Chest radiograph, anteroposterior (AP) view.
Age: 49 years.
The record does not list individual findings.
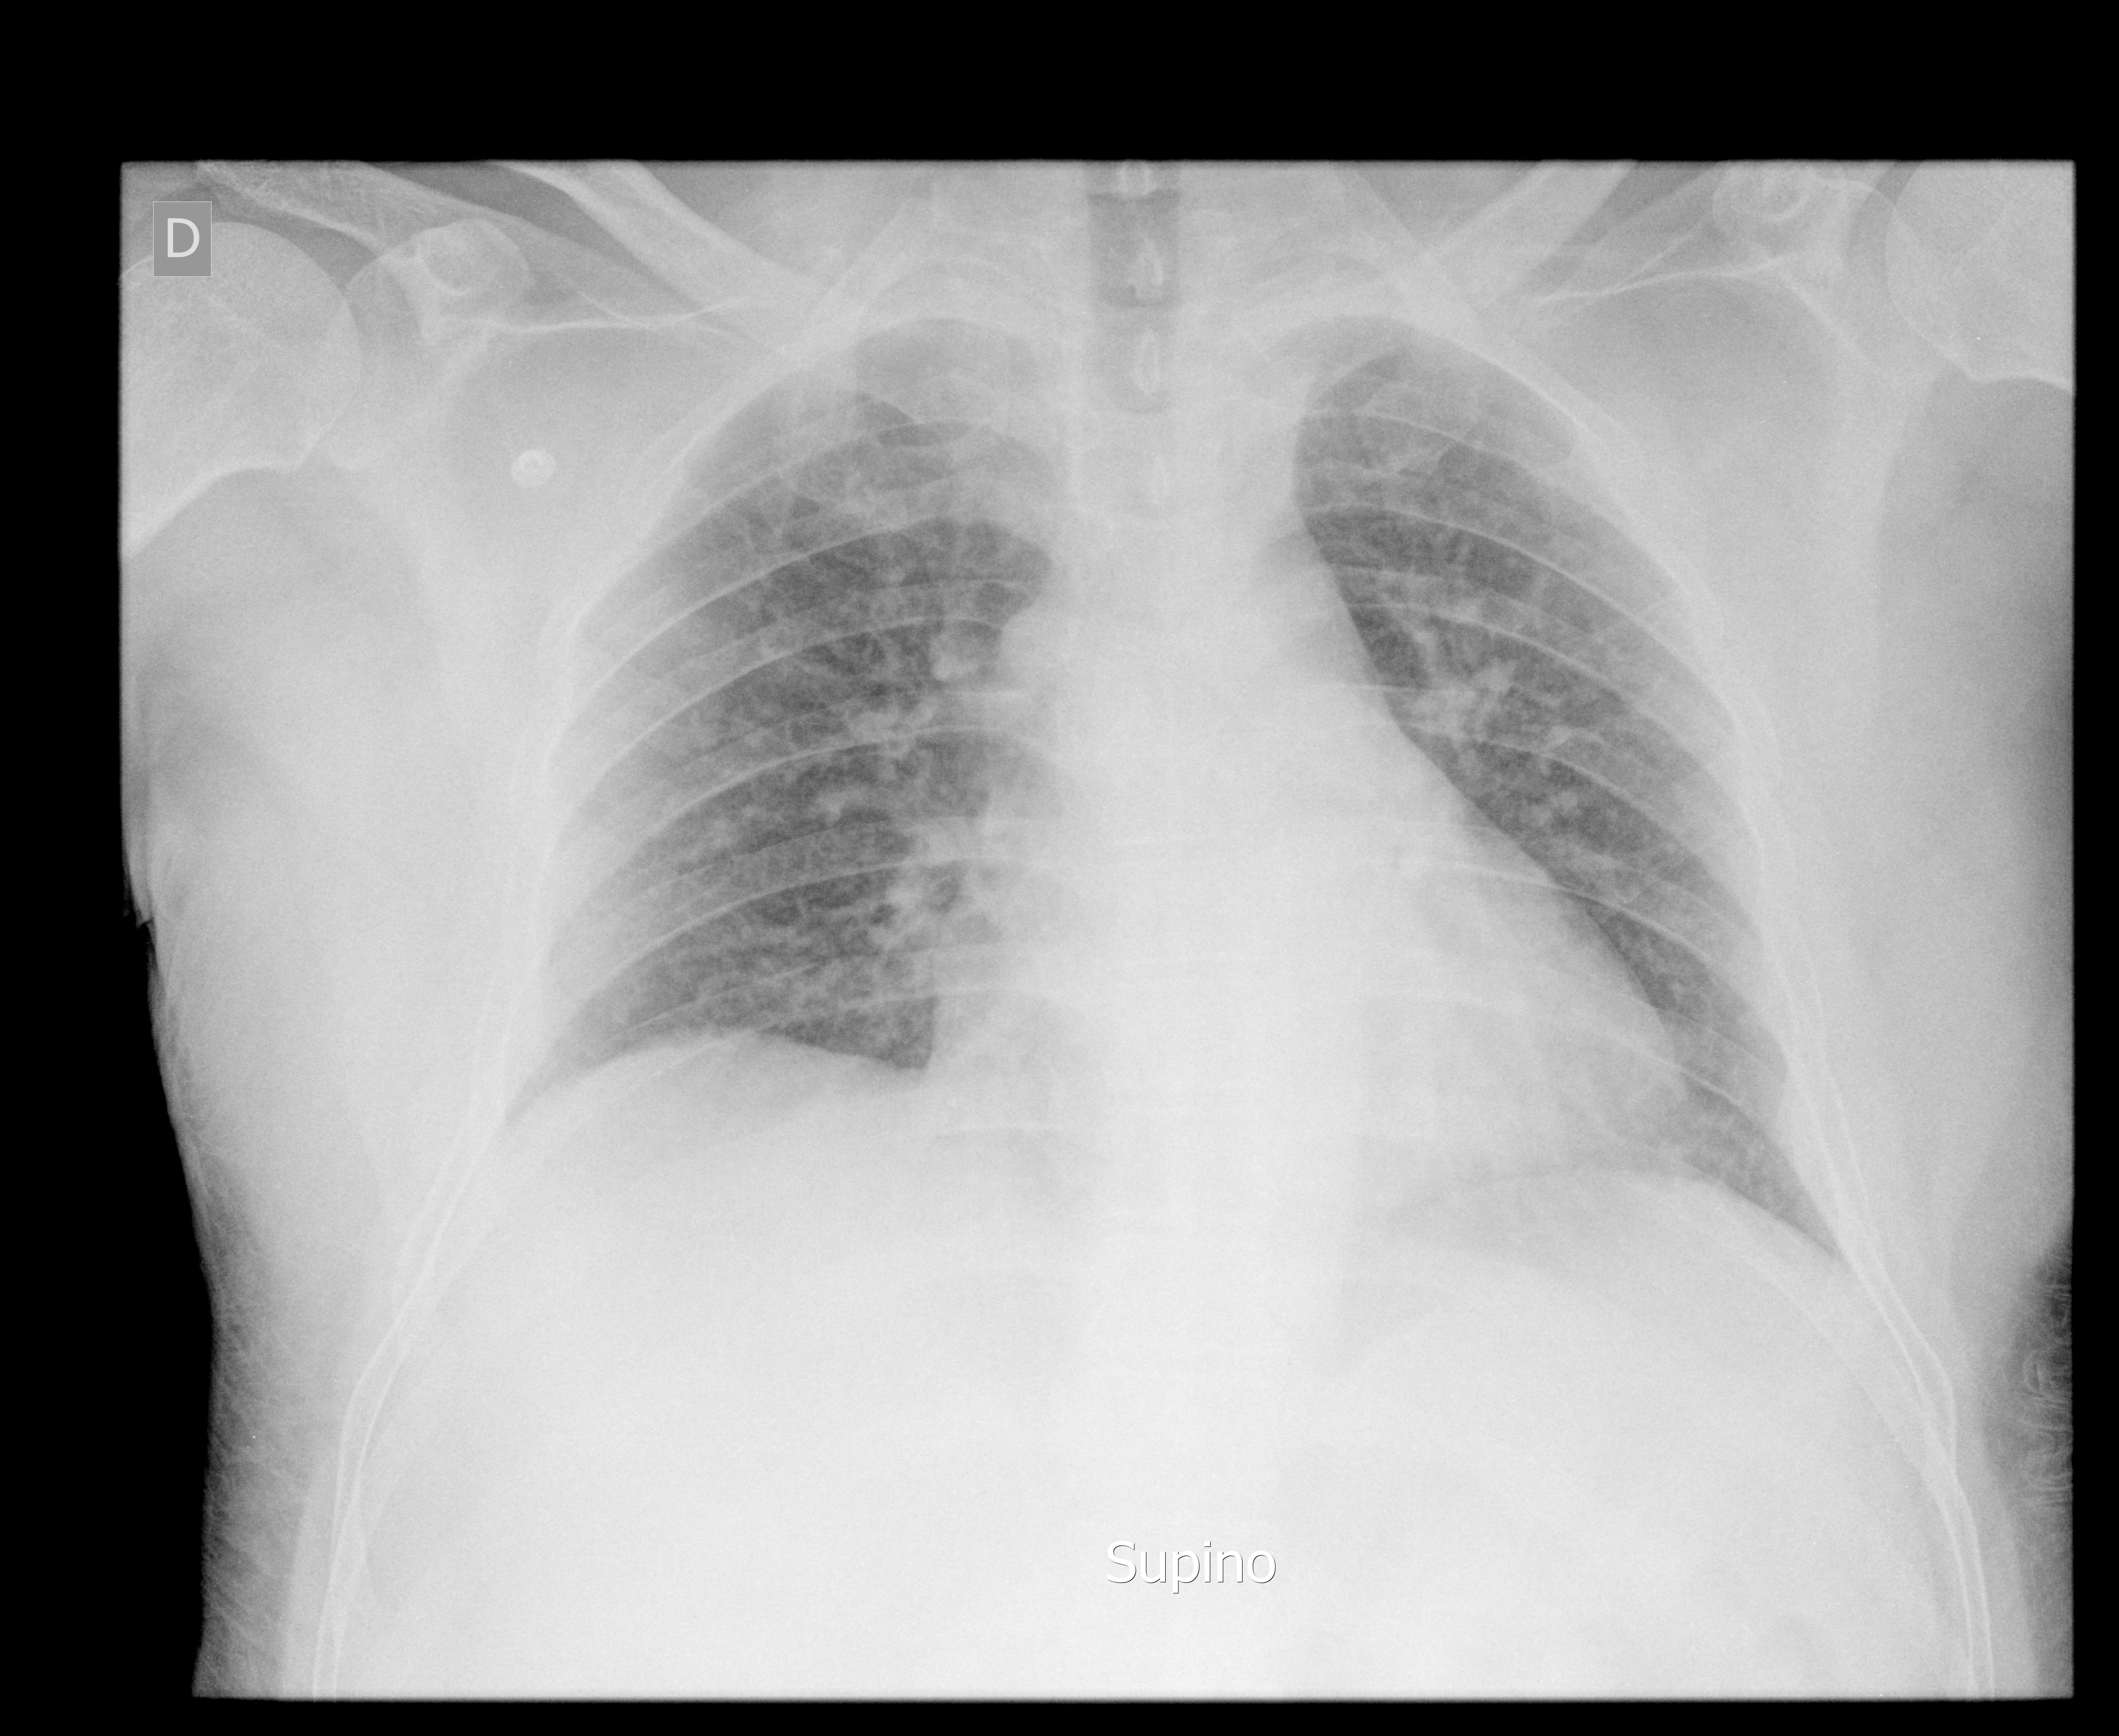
{
  "sex": "male",
  "covid19_swab": "negative (virus not detected)"
}